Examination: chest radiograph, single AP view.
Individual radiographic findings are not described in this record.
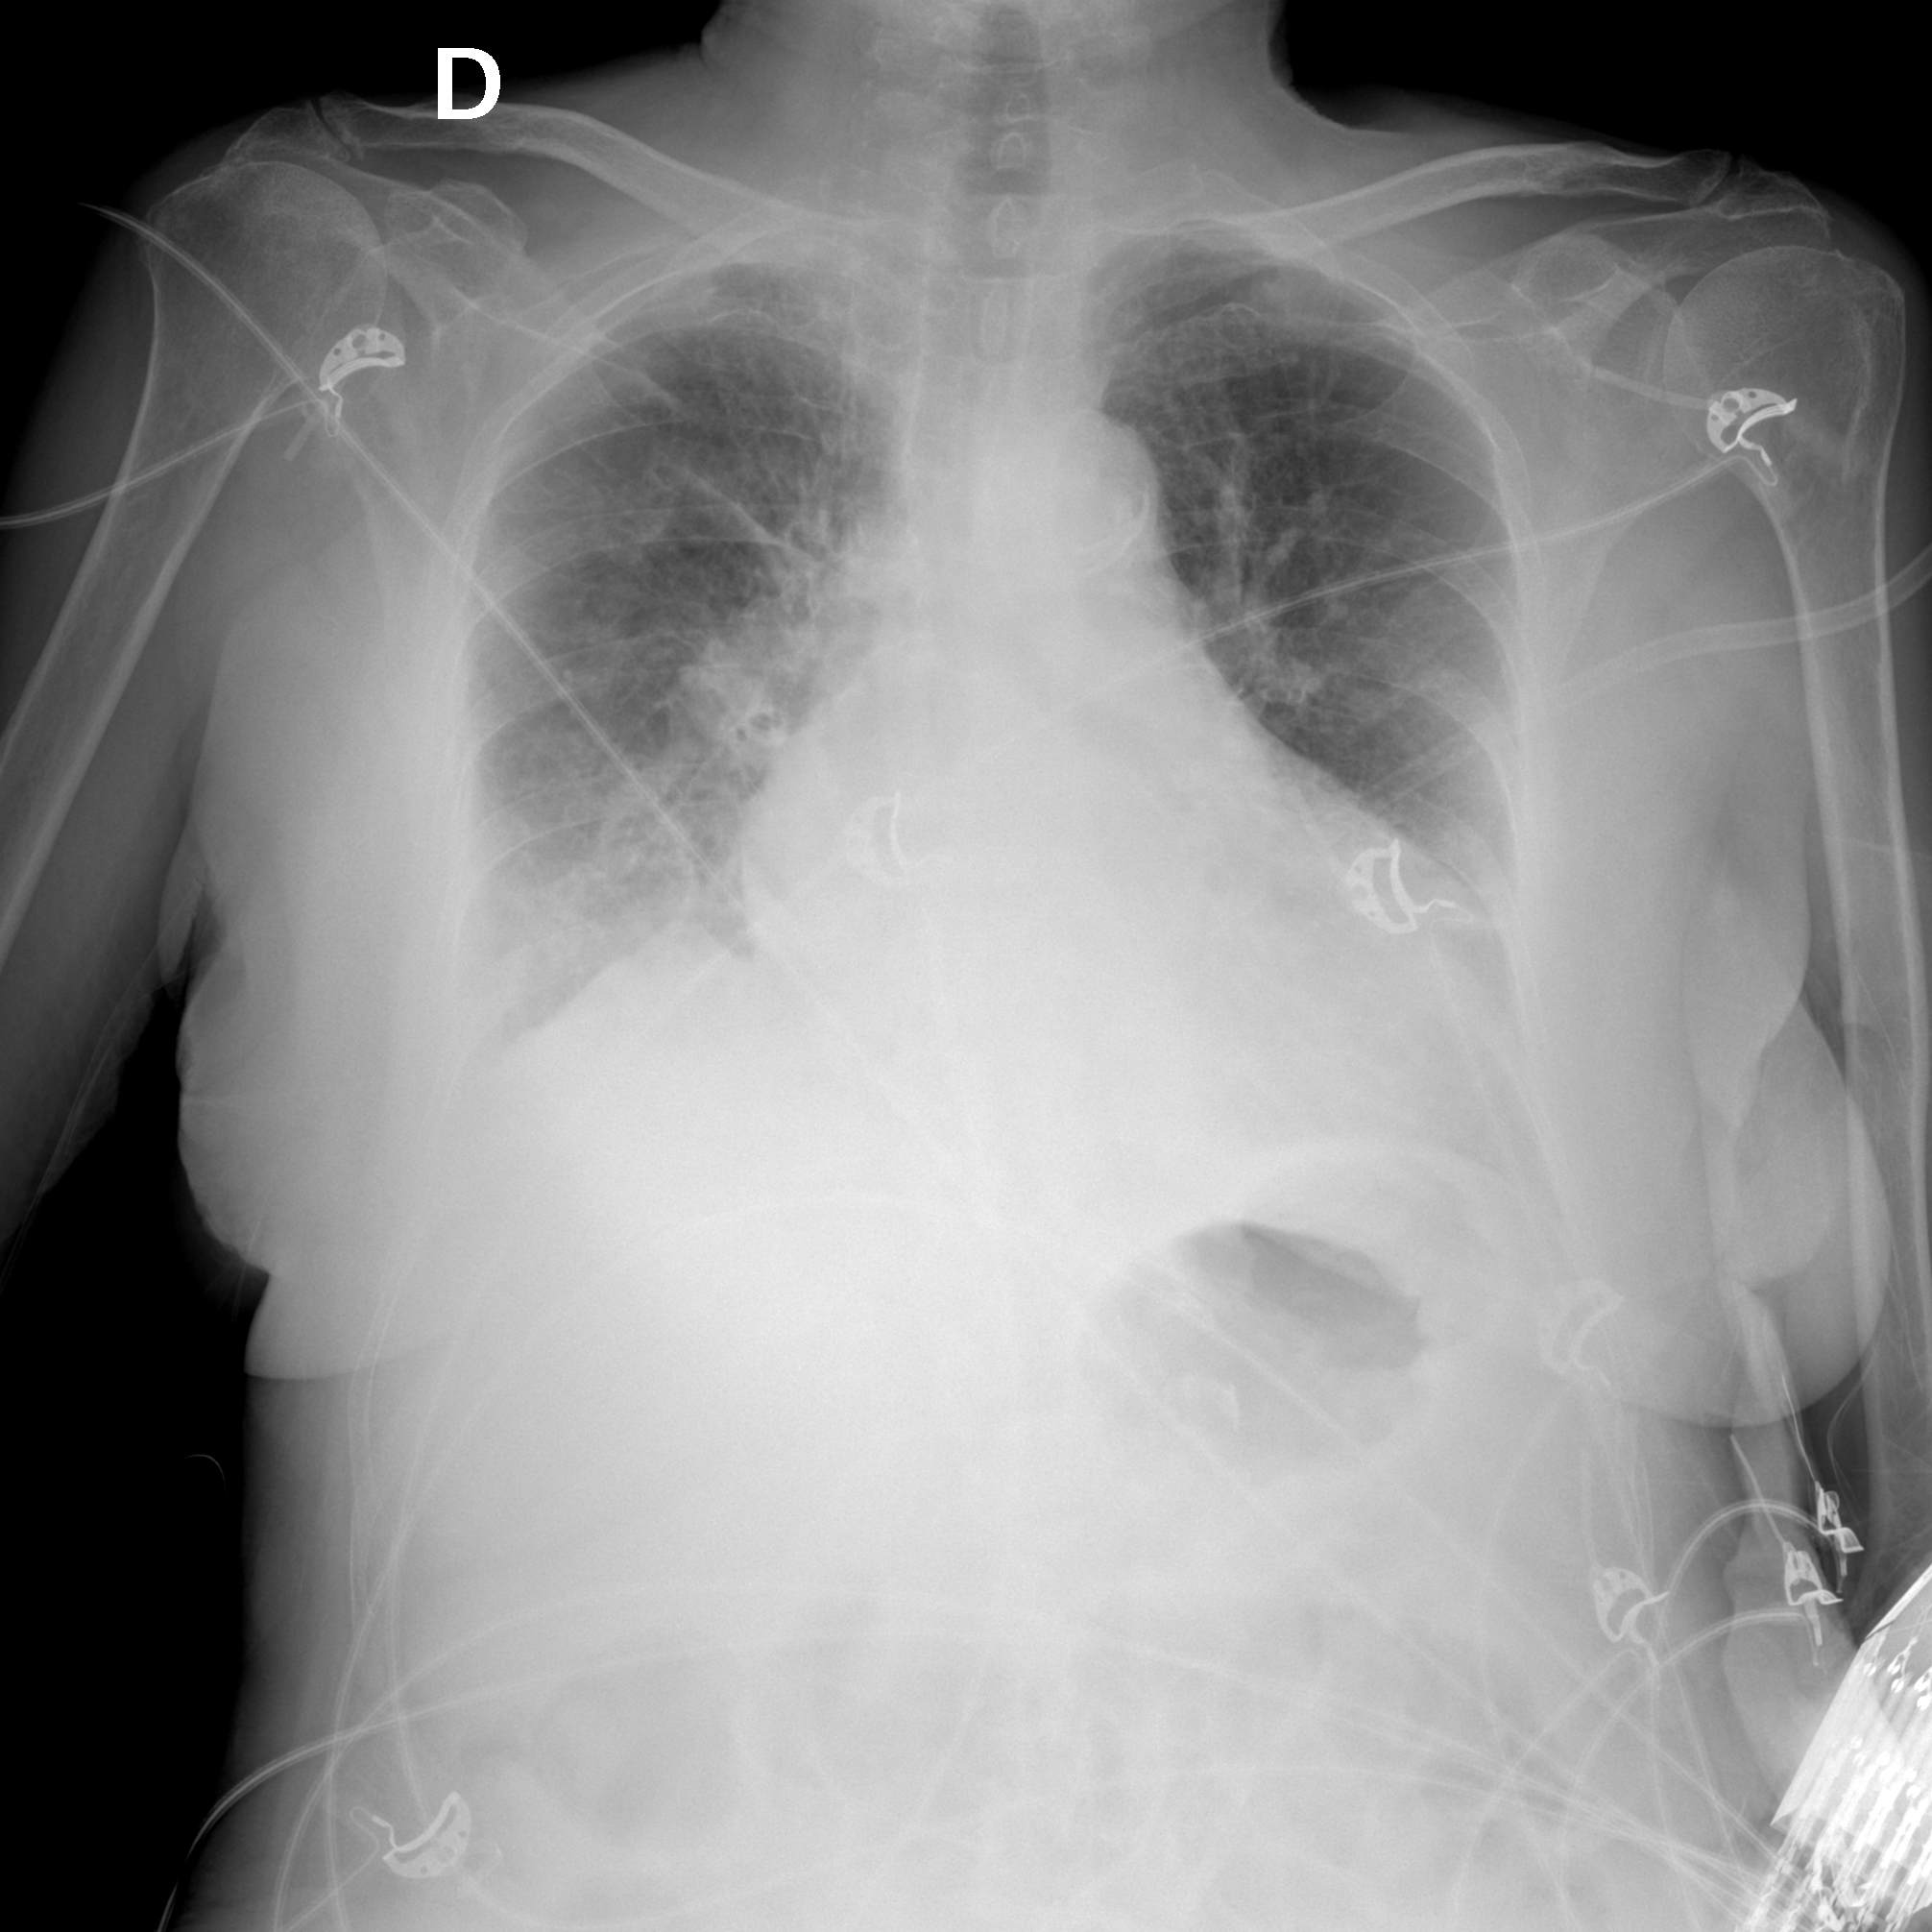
Laboratory testing of a nasopharyngeal swab was positive for SARS-CoV-2.